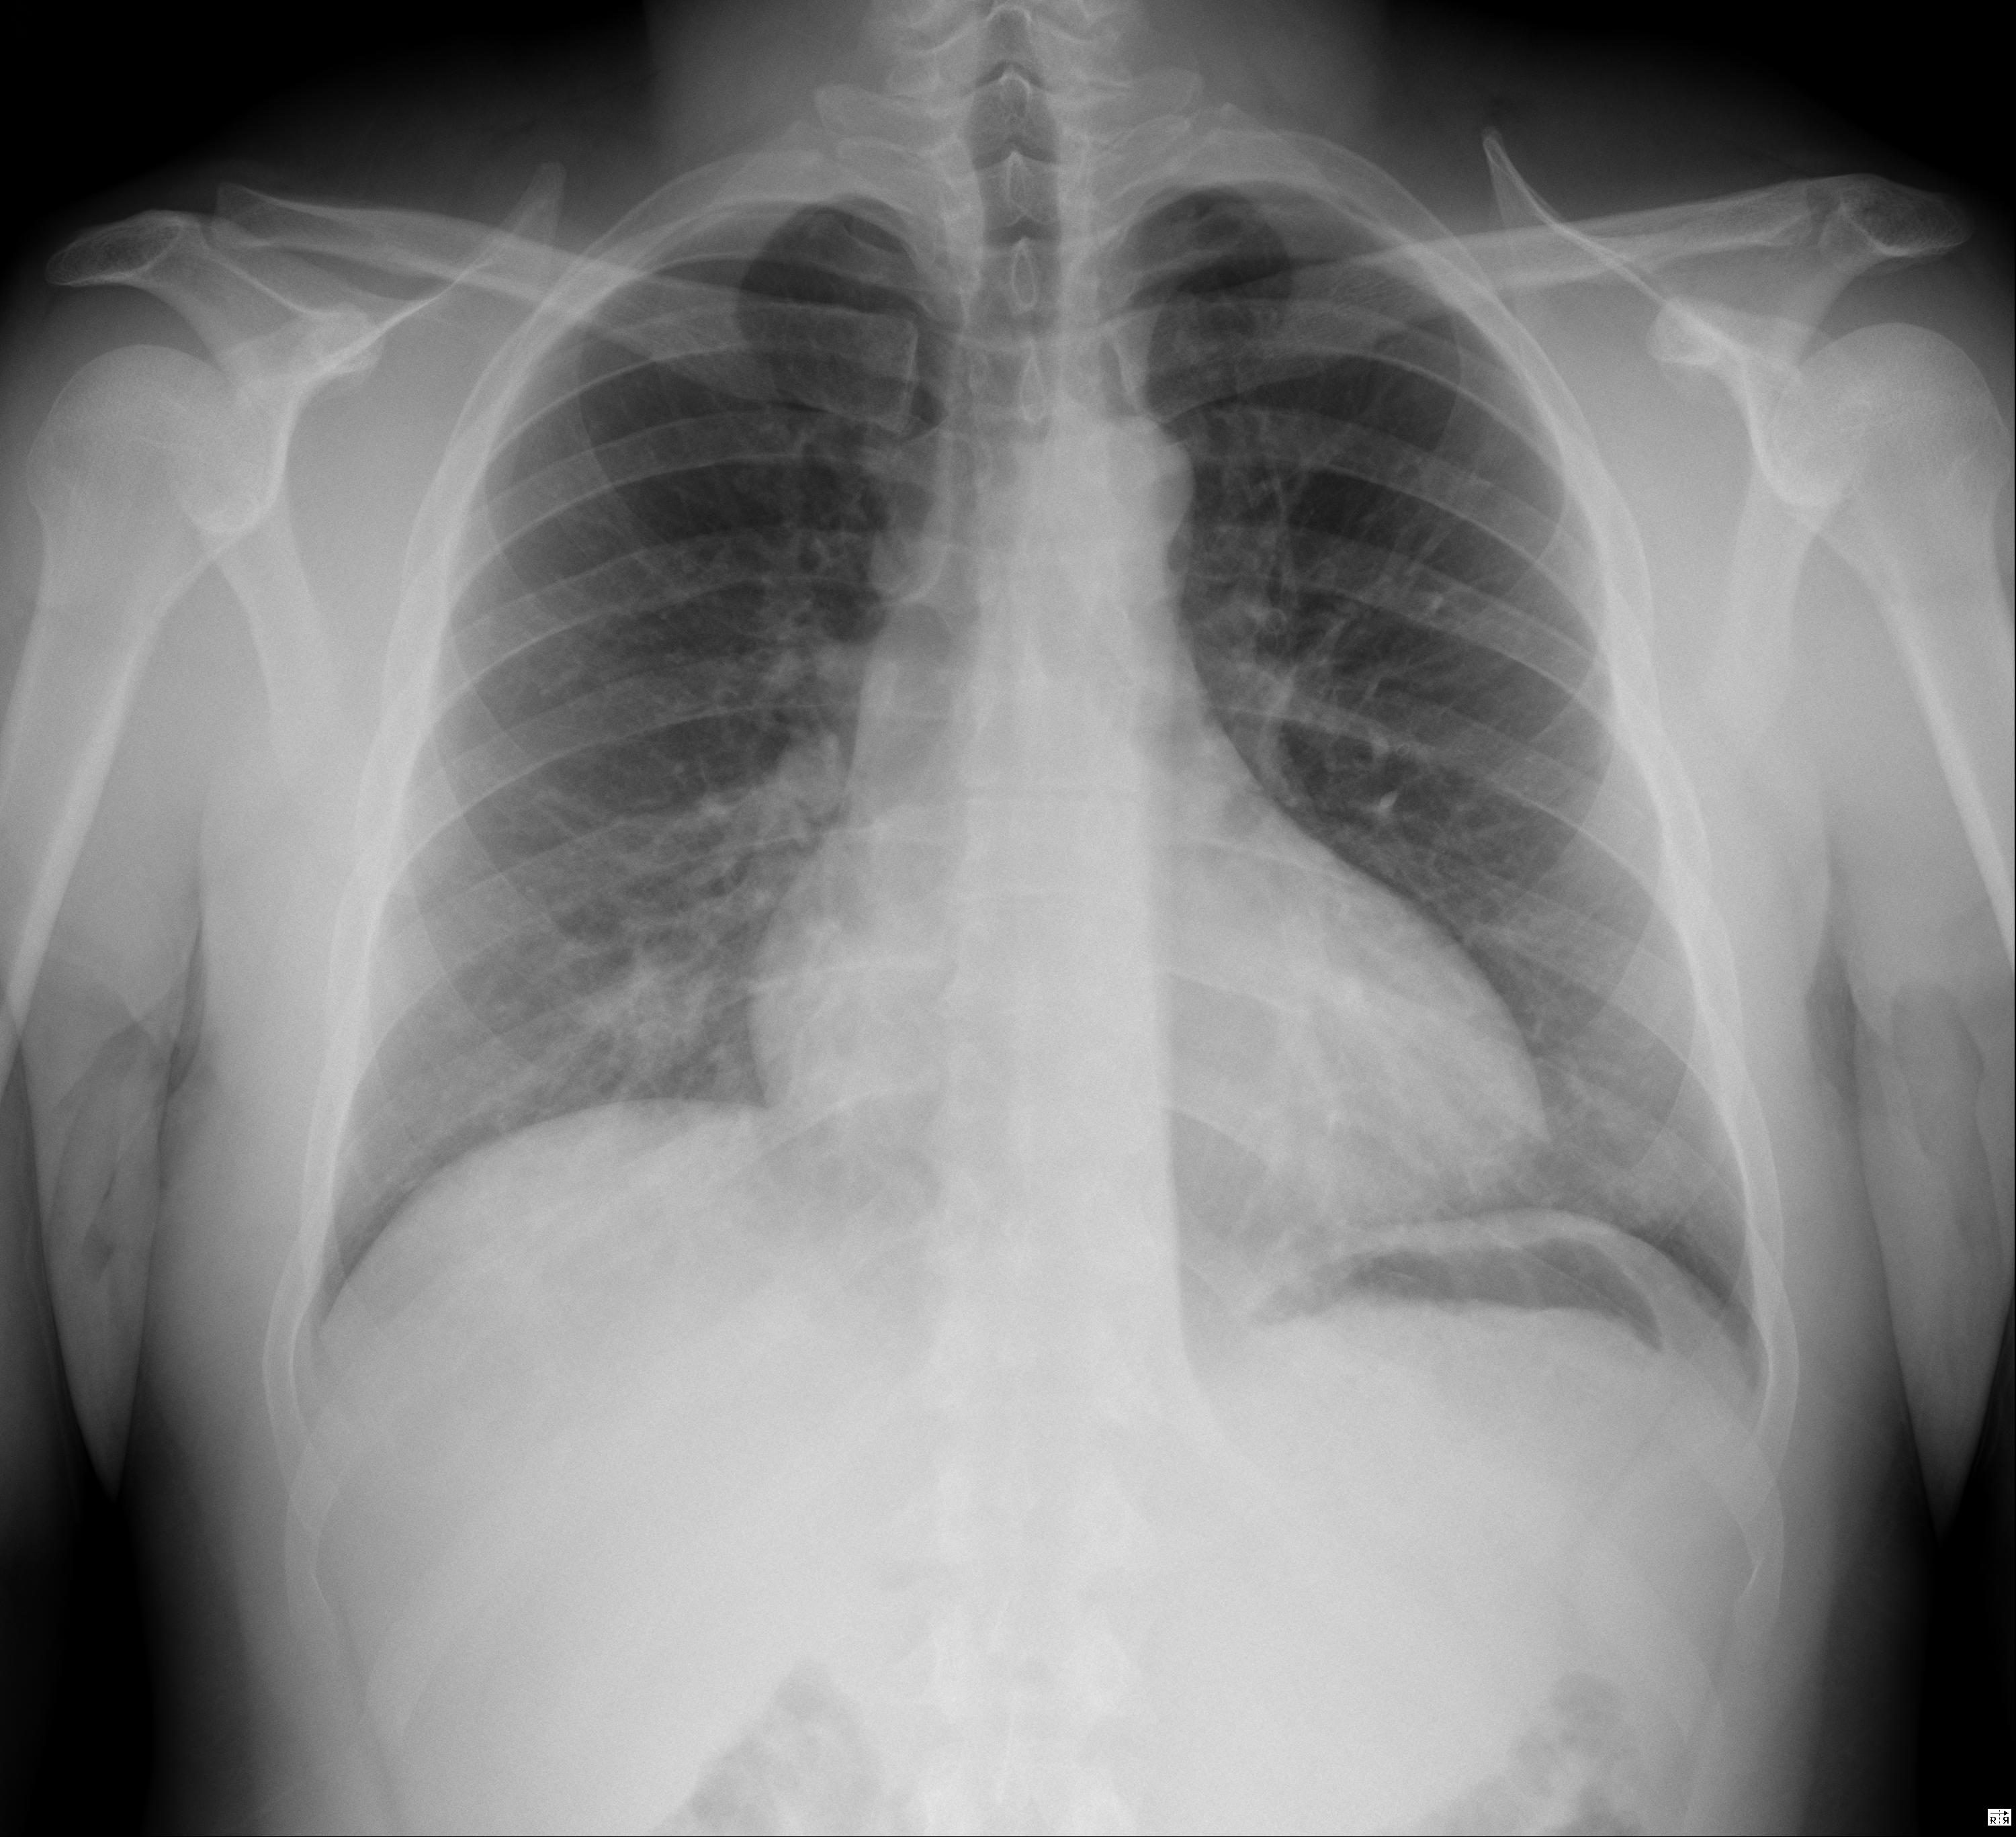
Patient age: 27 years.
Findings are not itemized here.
Study: chest X-ray
View: PA (posteroanterior)
Patient sex: male
SARS-CoV-2 swab result: positive